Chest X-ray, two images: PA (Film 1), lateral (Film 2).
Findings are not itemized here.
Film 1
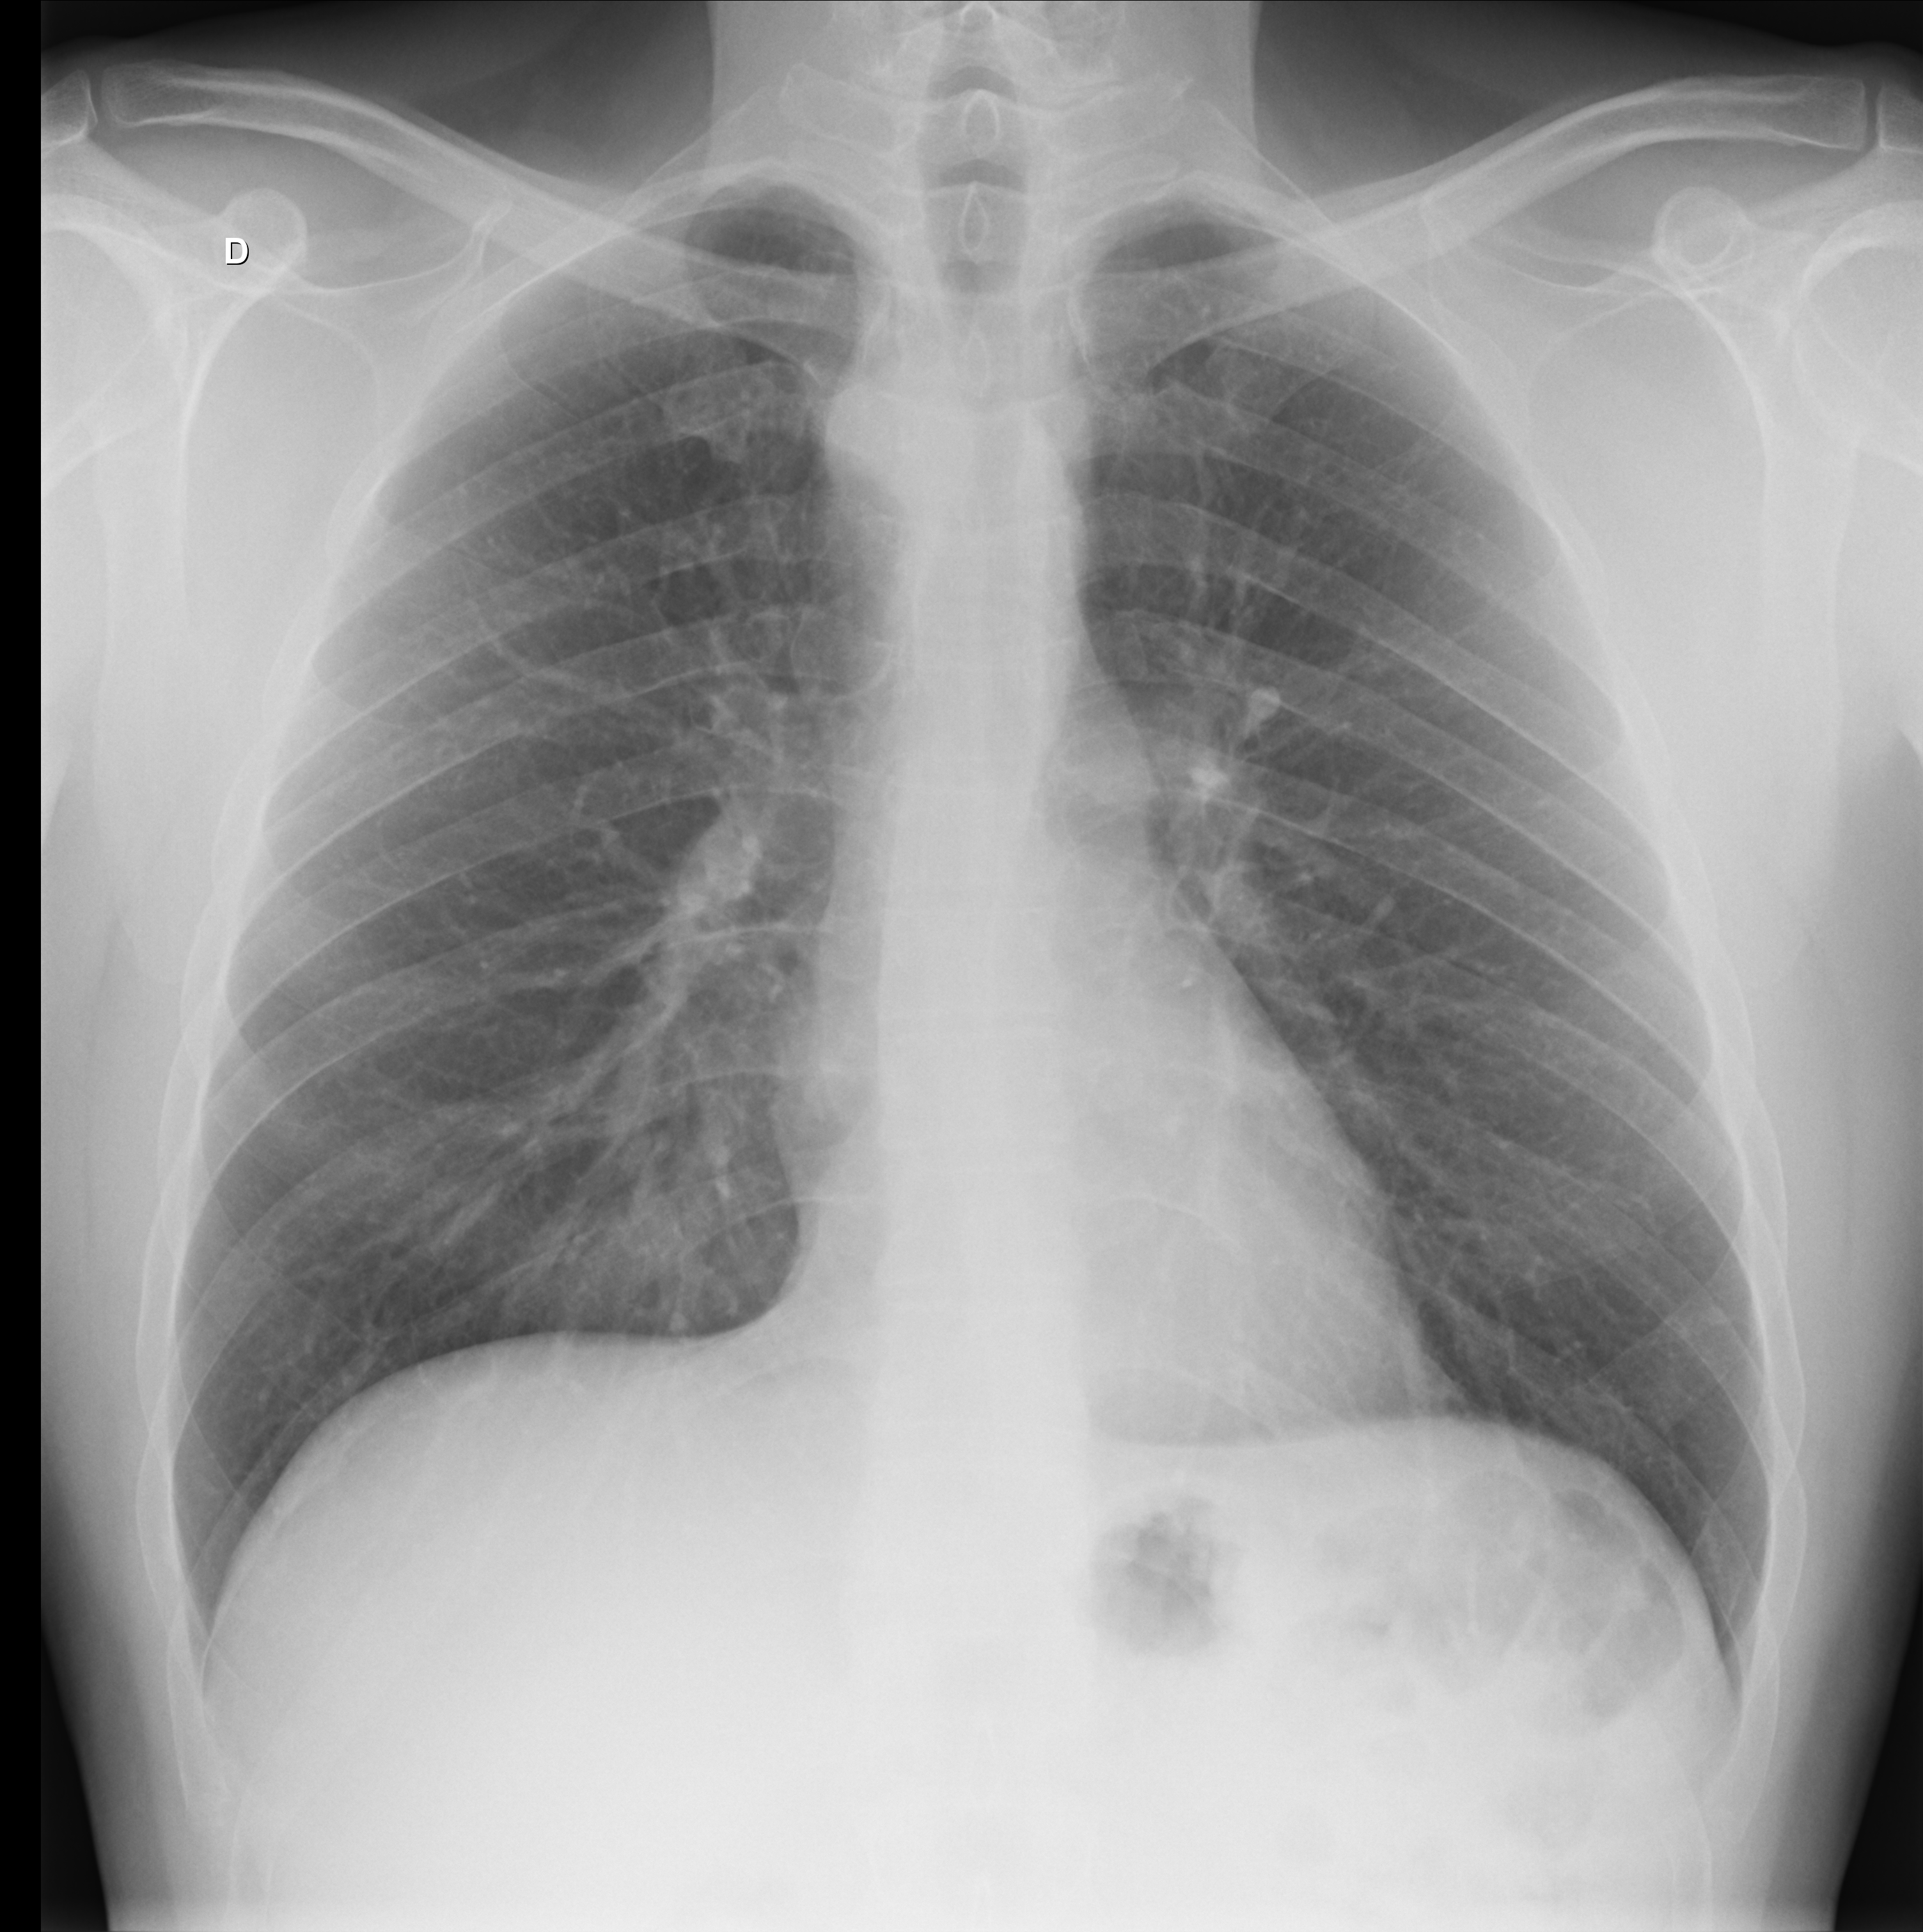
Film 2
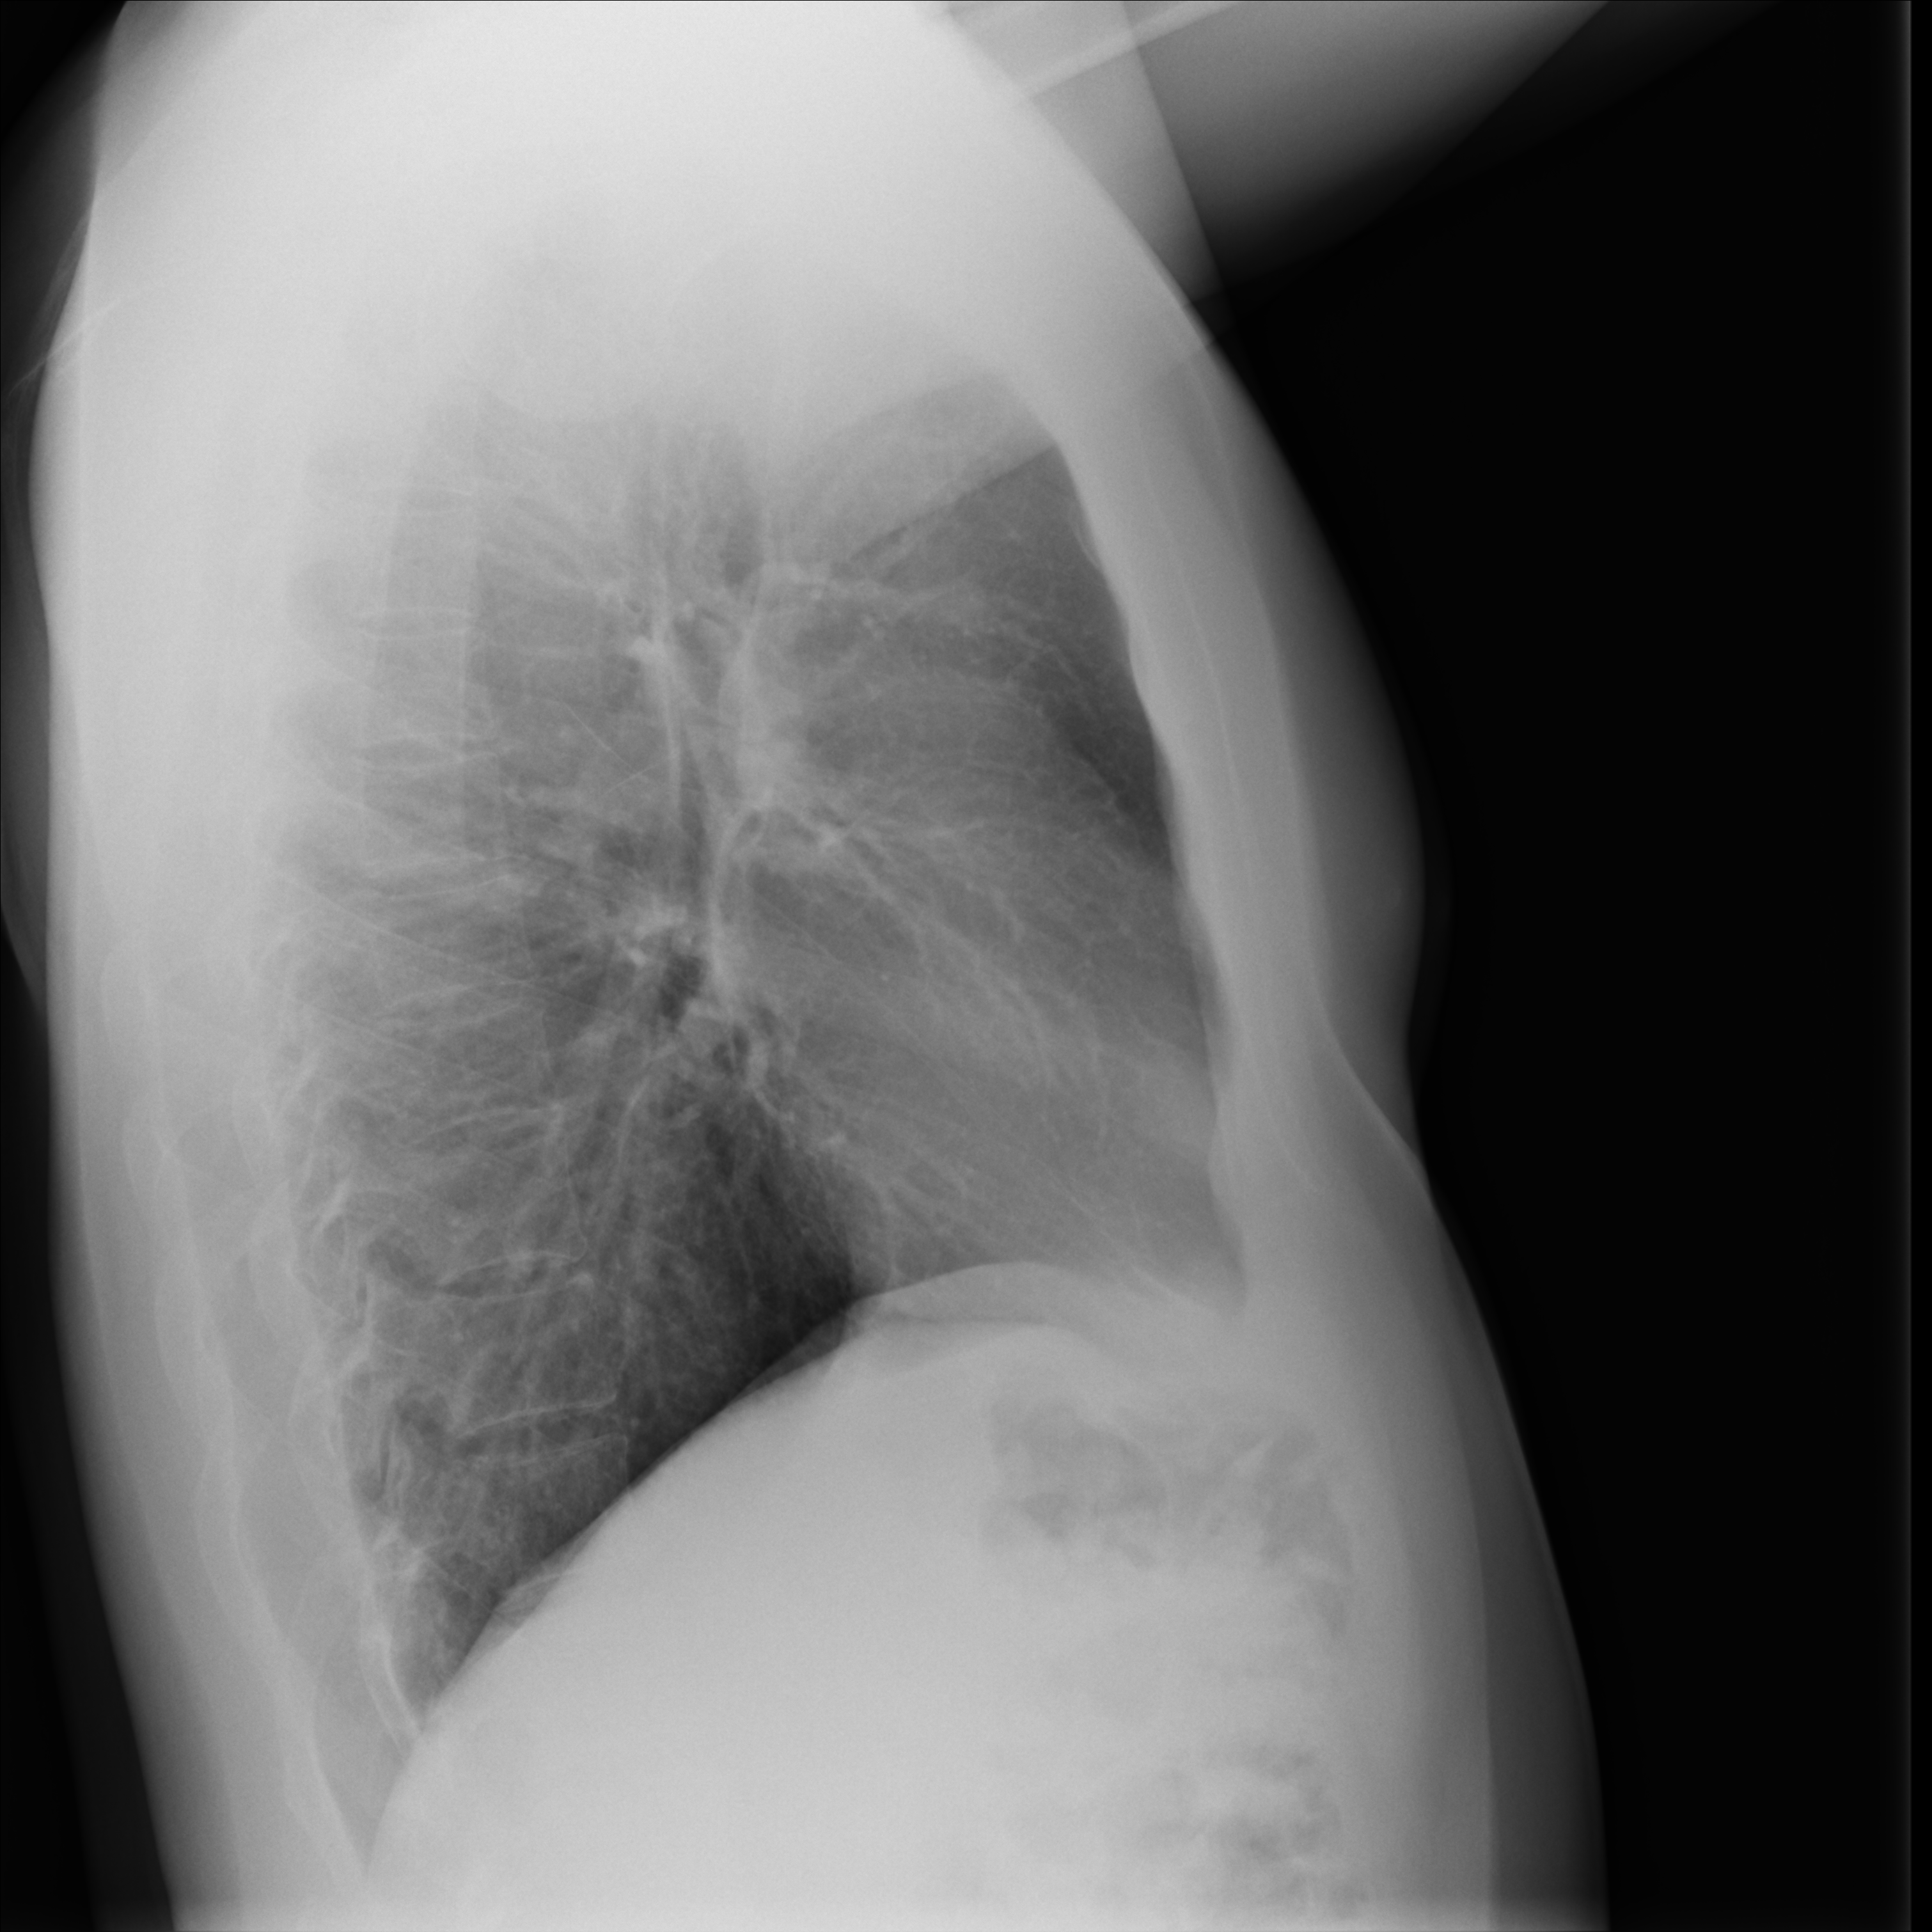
The patient tested negative for COVID-19 on a nasopharyngeal swab.
No apparent lung abnormality was recorded.